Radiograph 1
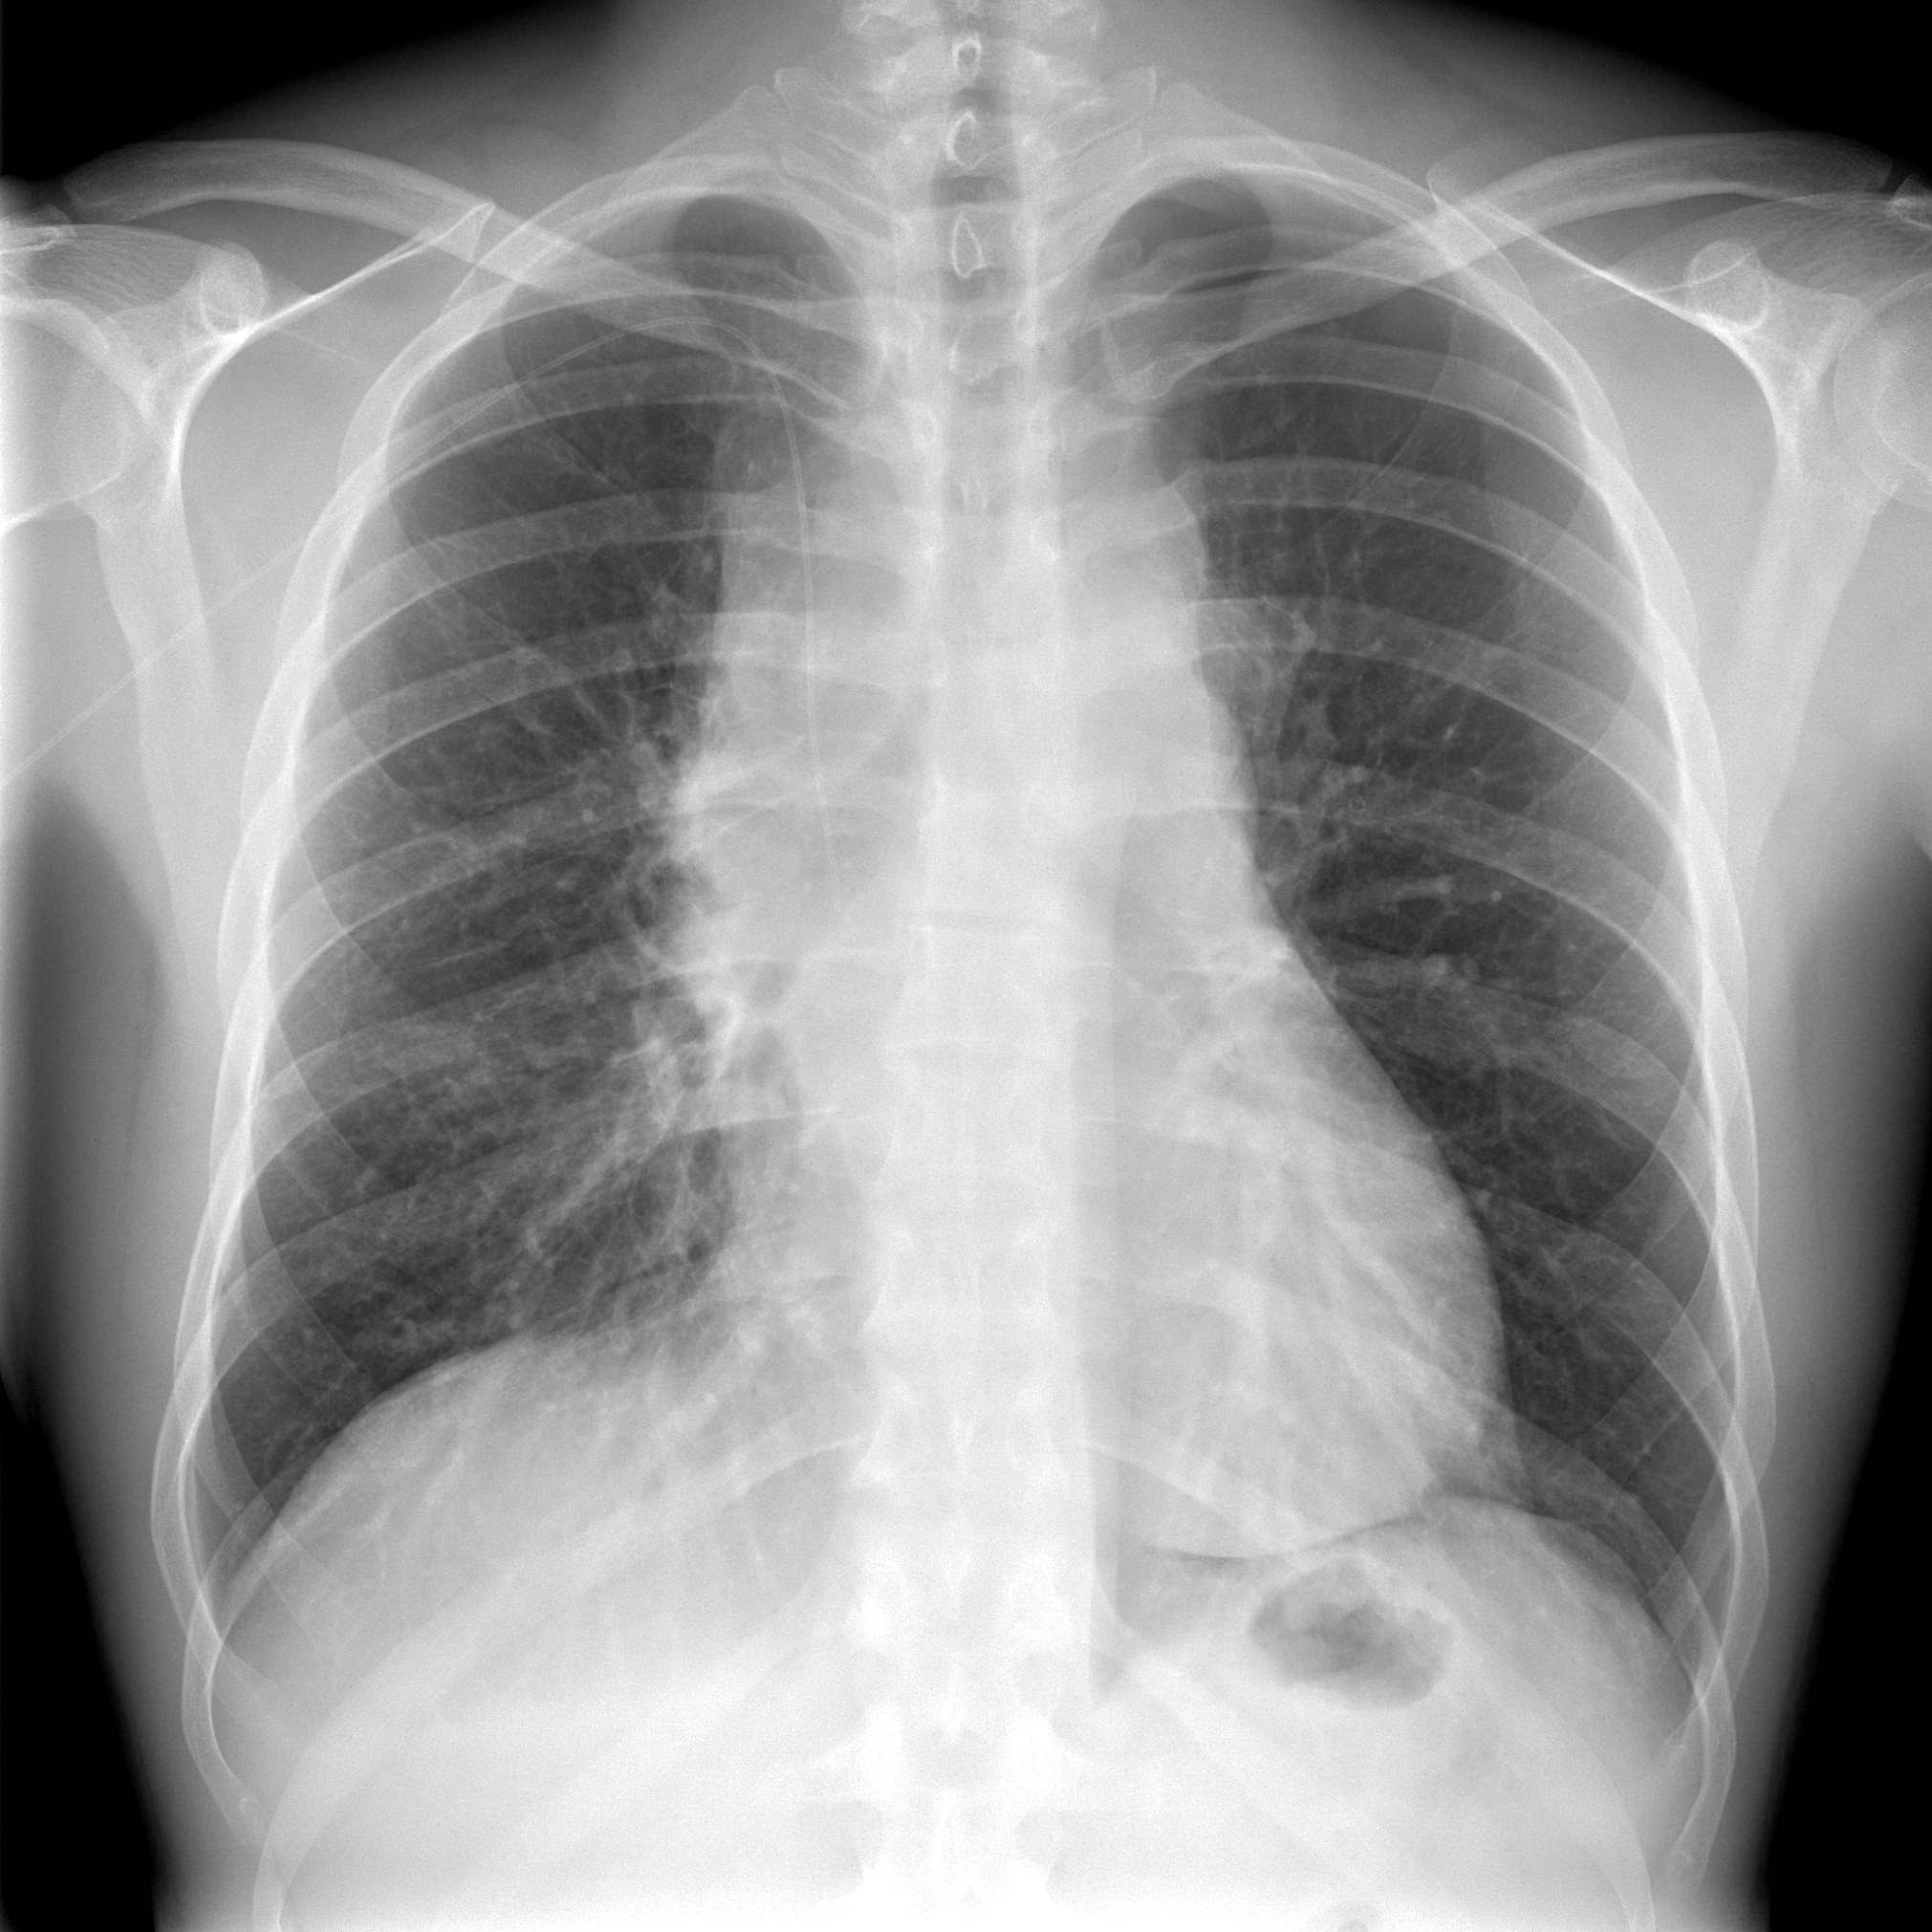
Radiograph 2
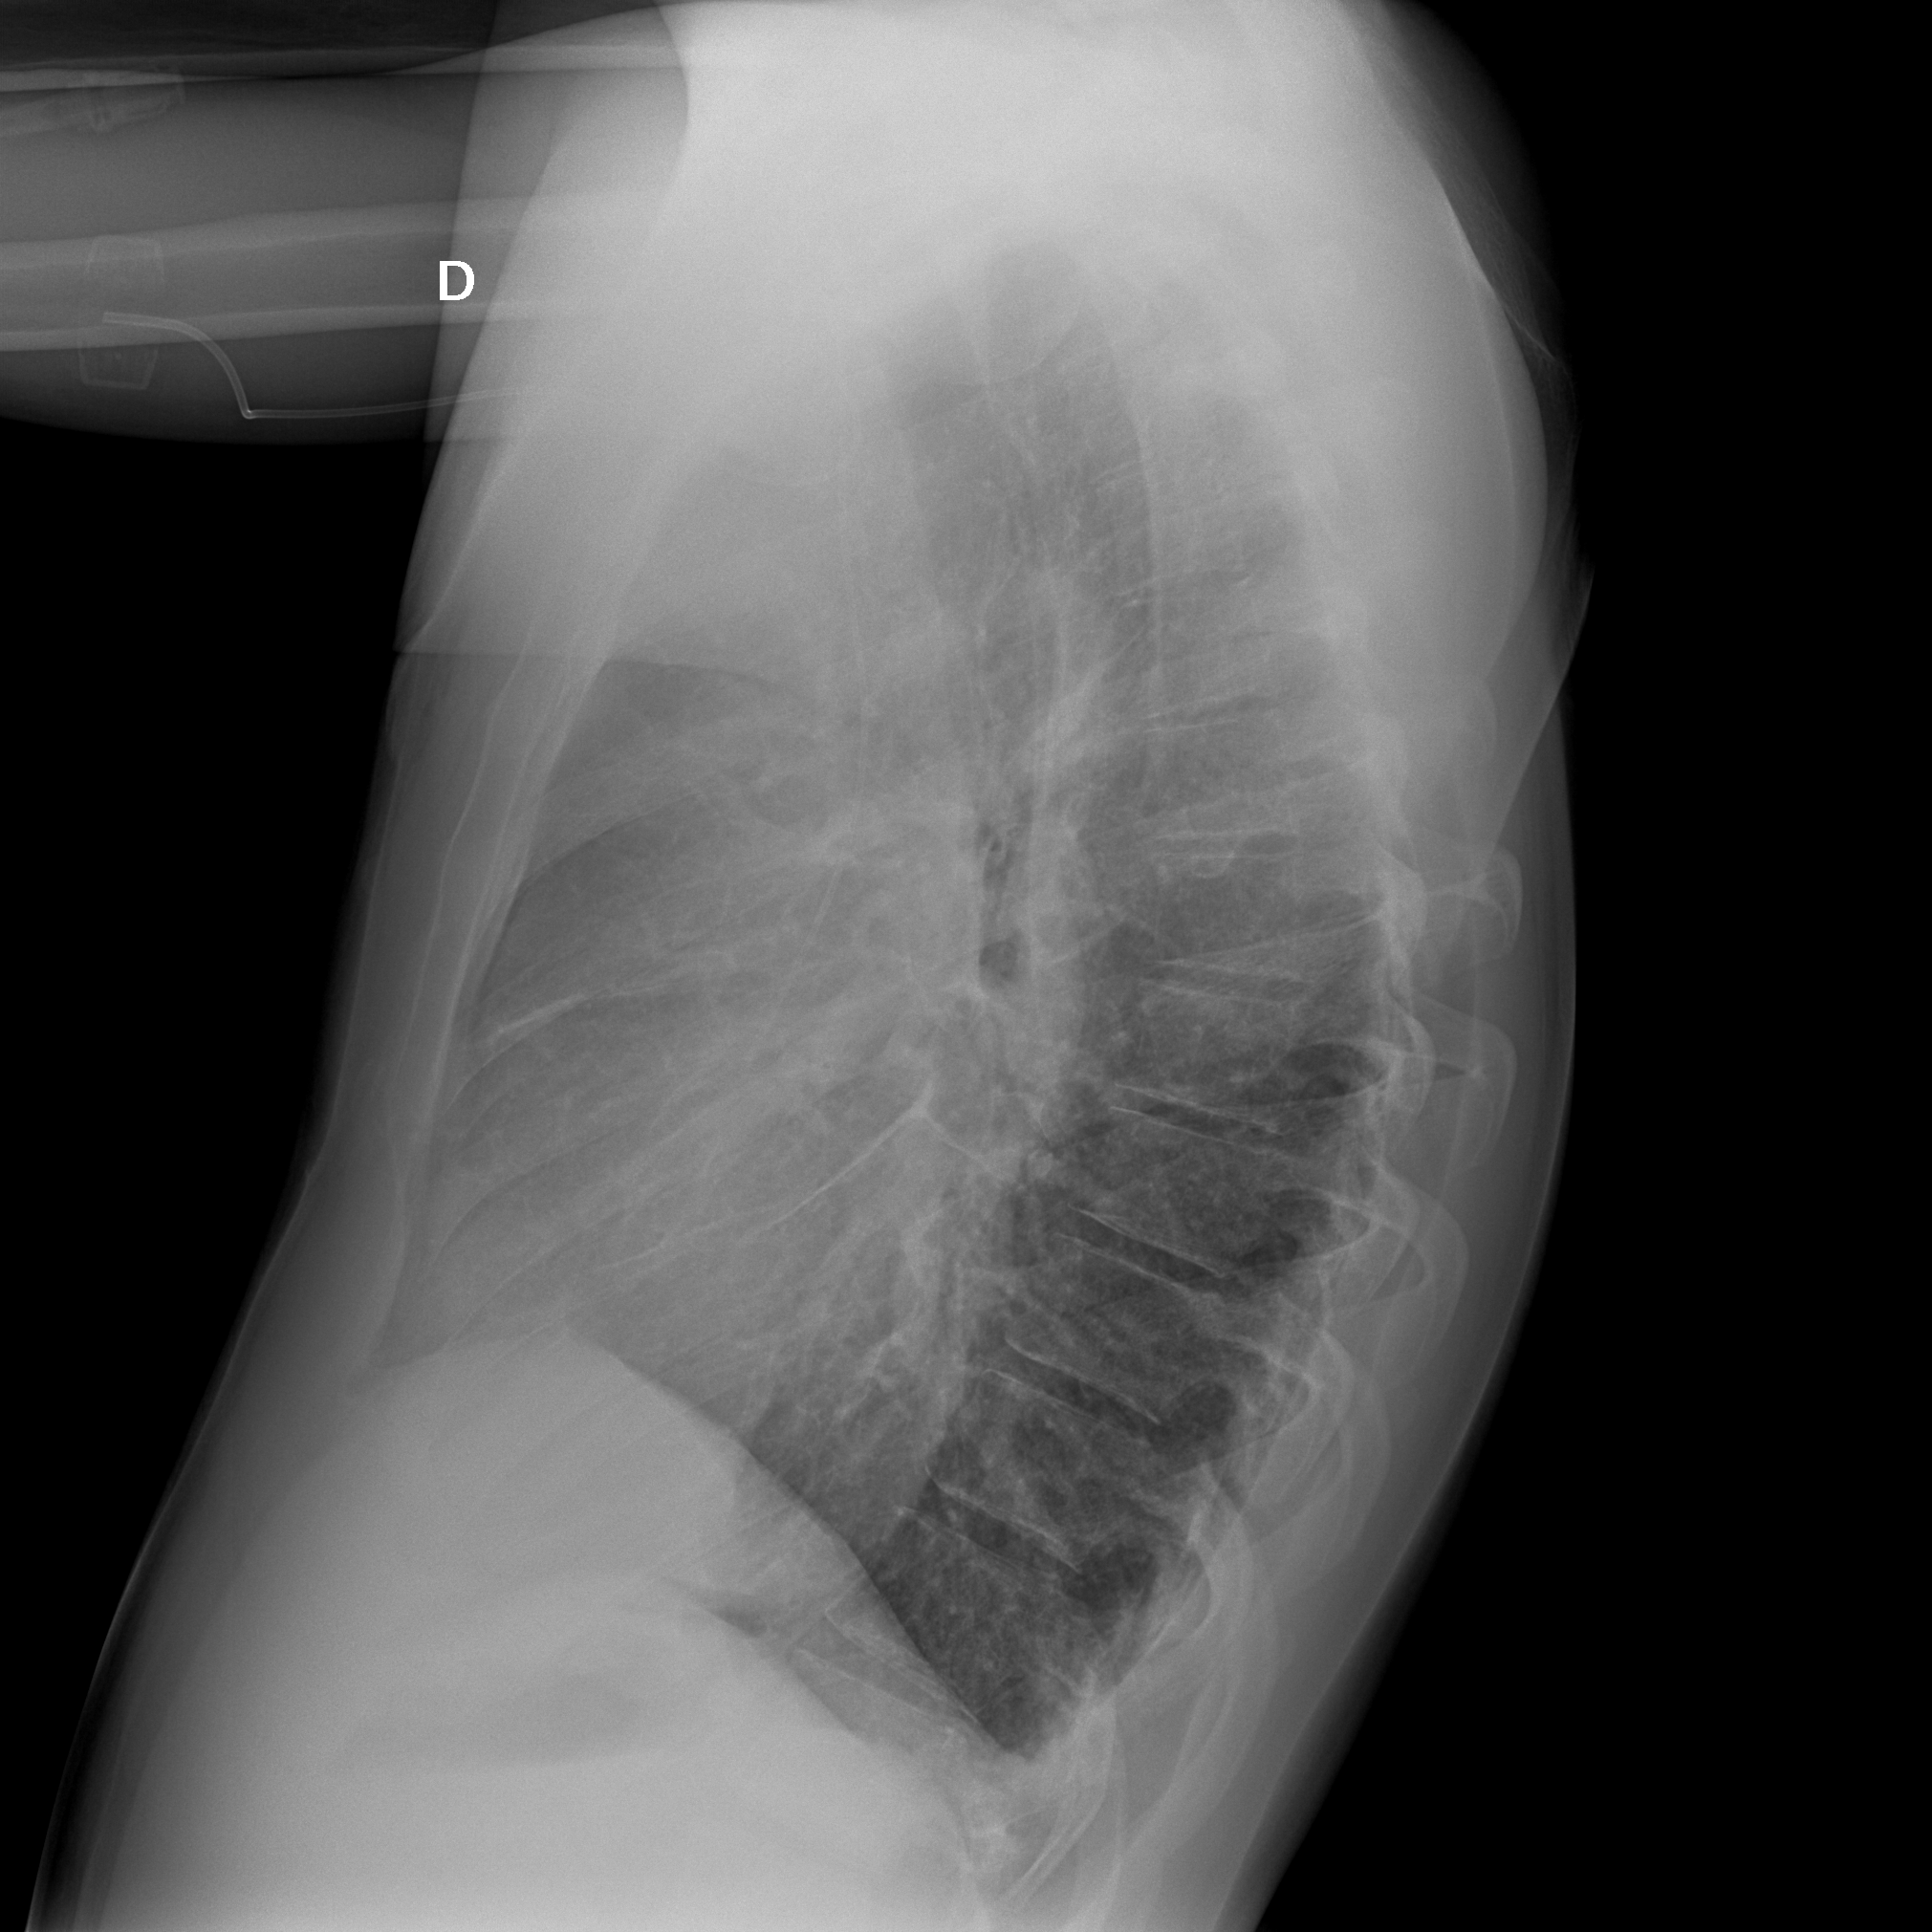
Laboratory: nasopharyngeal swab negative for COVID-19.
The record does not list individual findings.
Chest radiographs from one examination: PA (Radiograph 1), lateral (Radiograph 2).
At least one radiological finding was recorded.